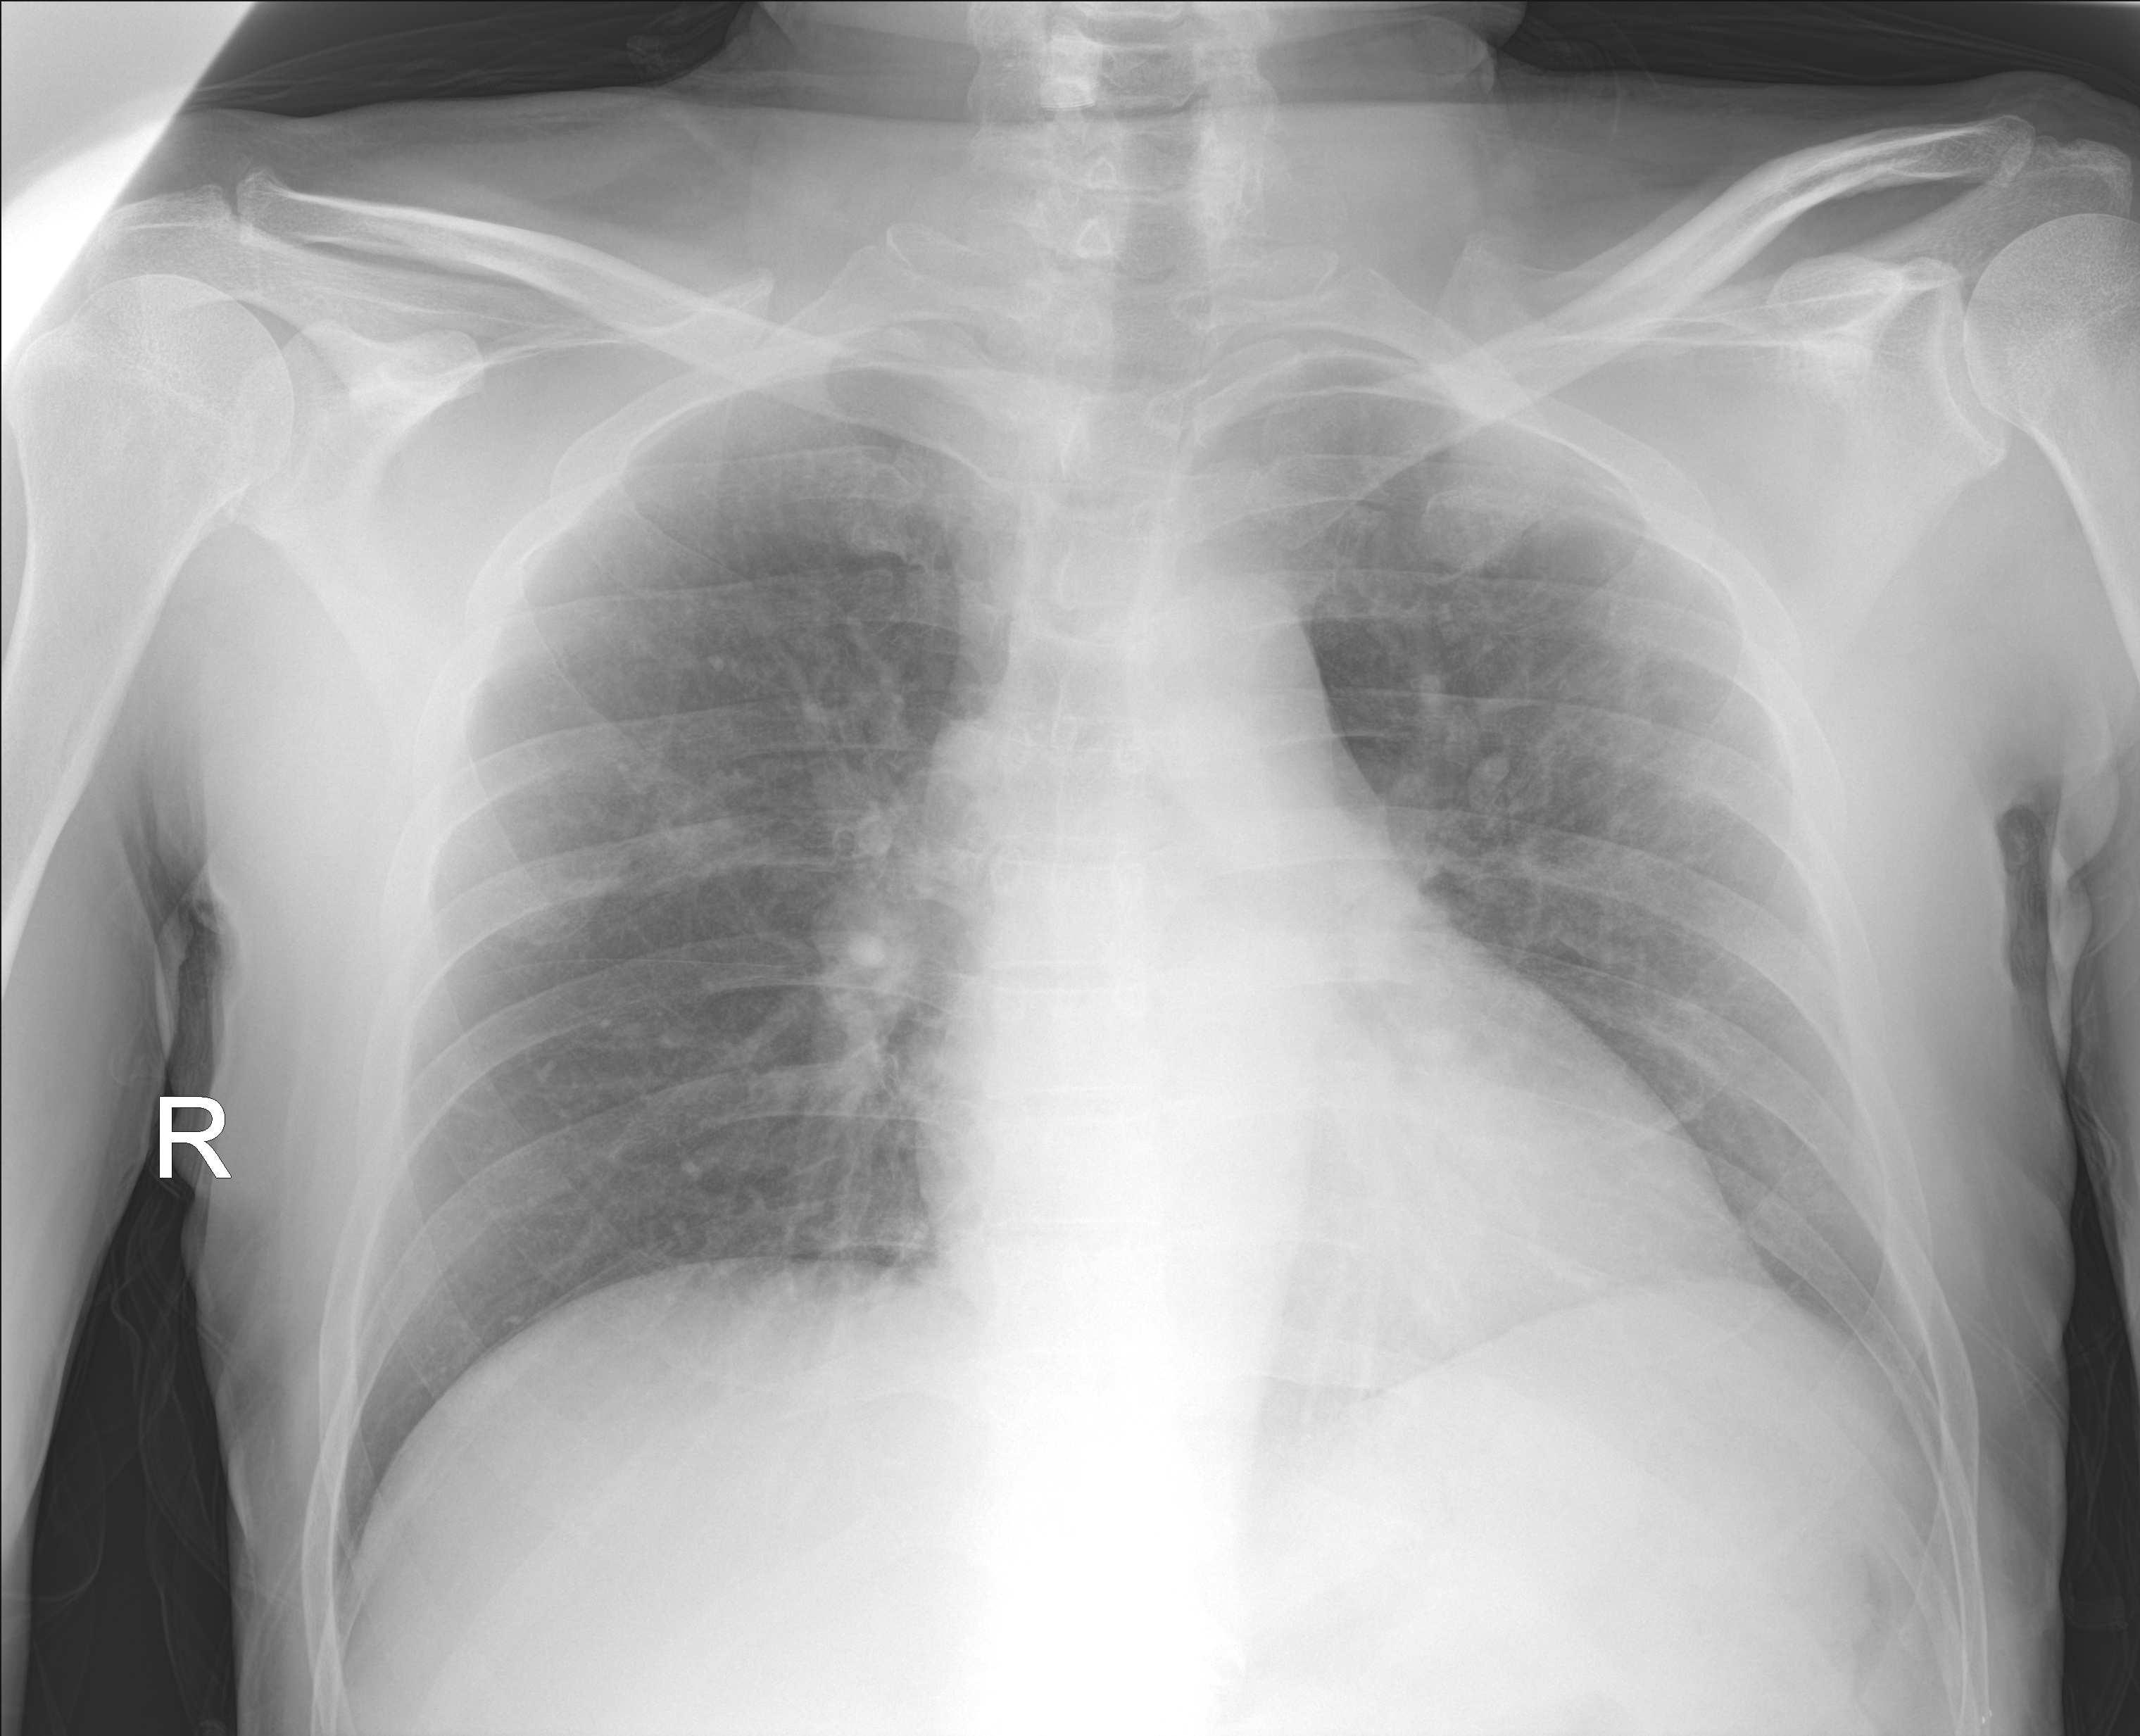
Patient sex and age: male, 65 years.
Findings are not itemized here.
Examination: chest radiograph, single AP view.
A nasopharyngeal swab did not detect SARS-CoV-2 in this patient.